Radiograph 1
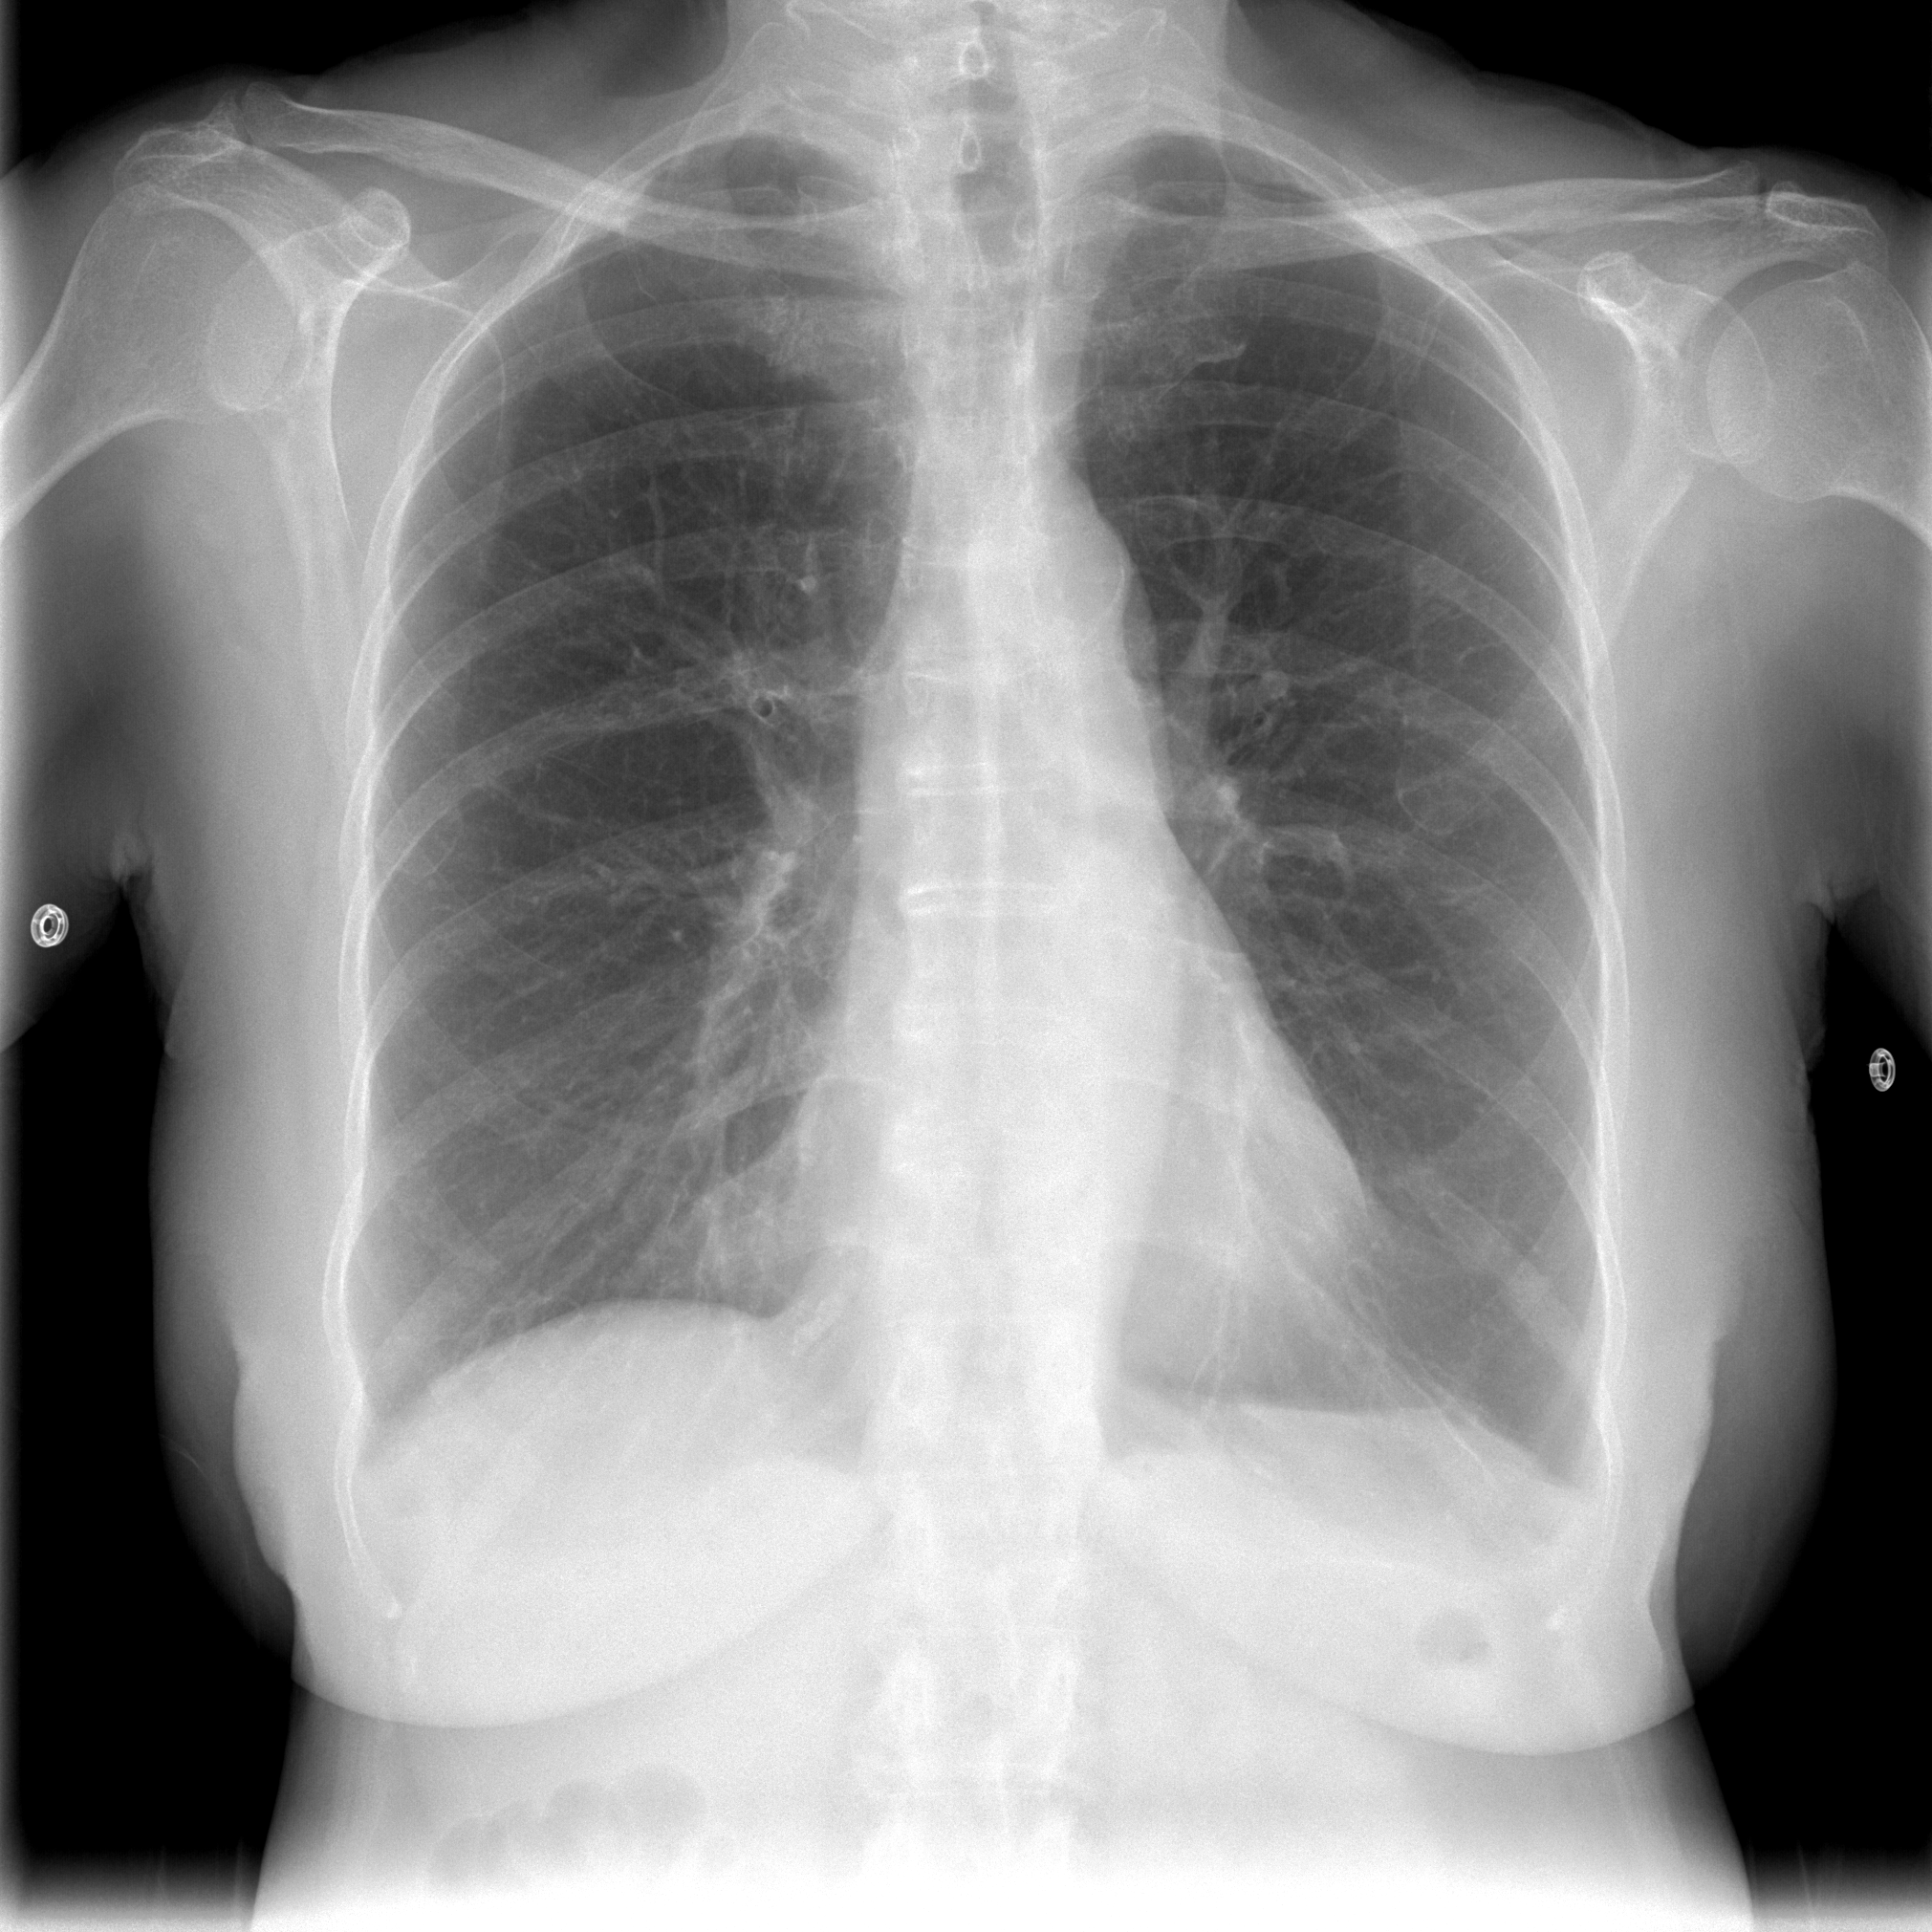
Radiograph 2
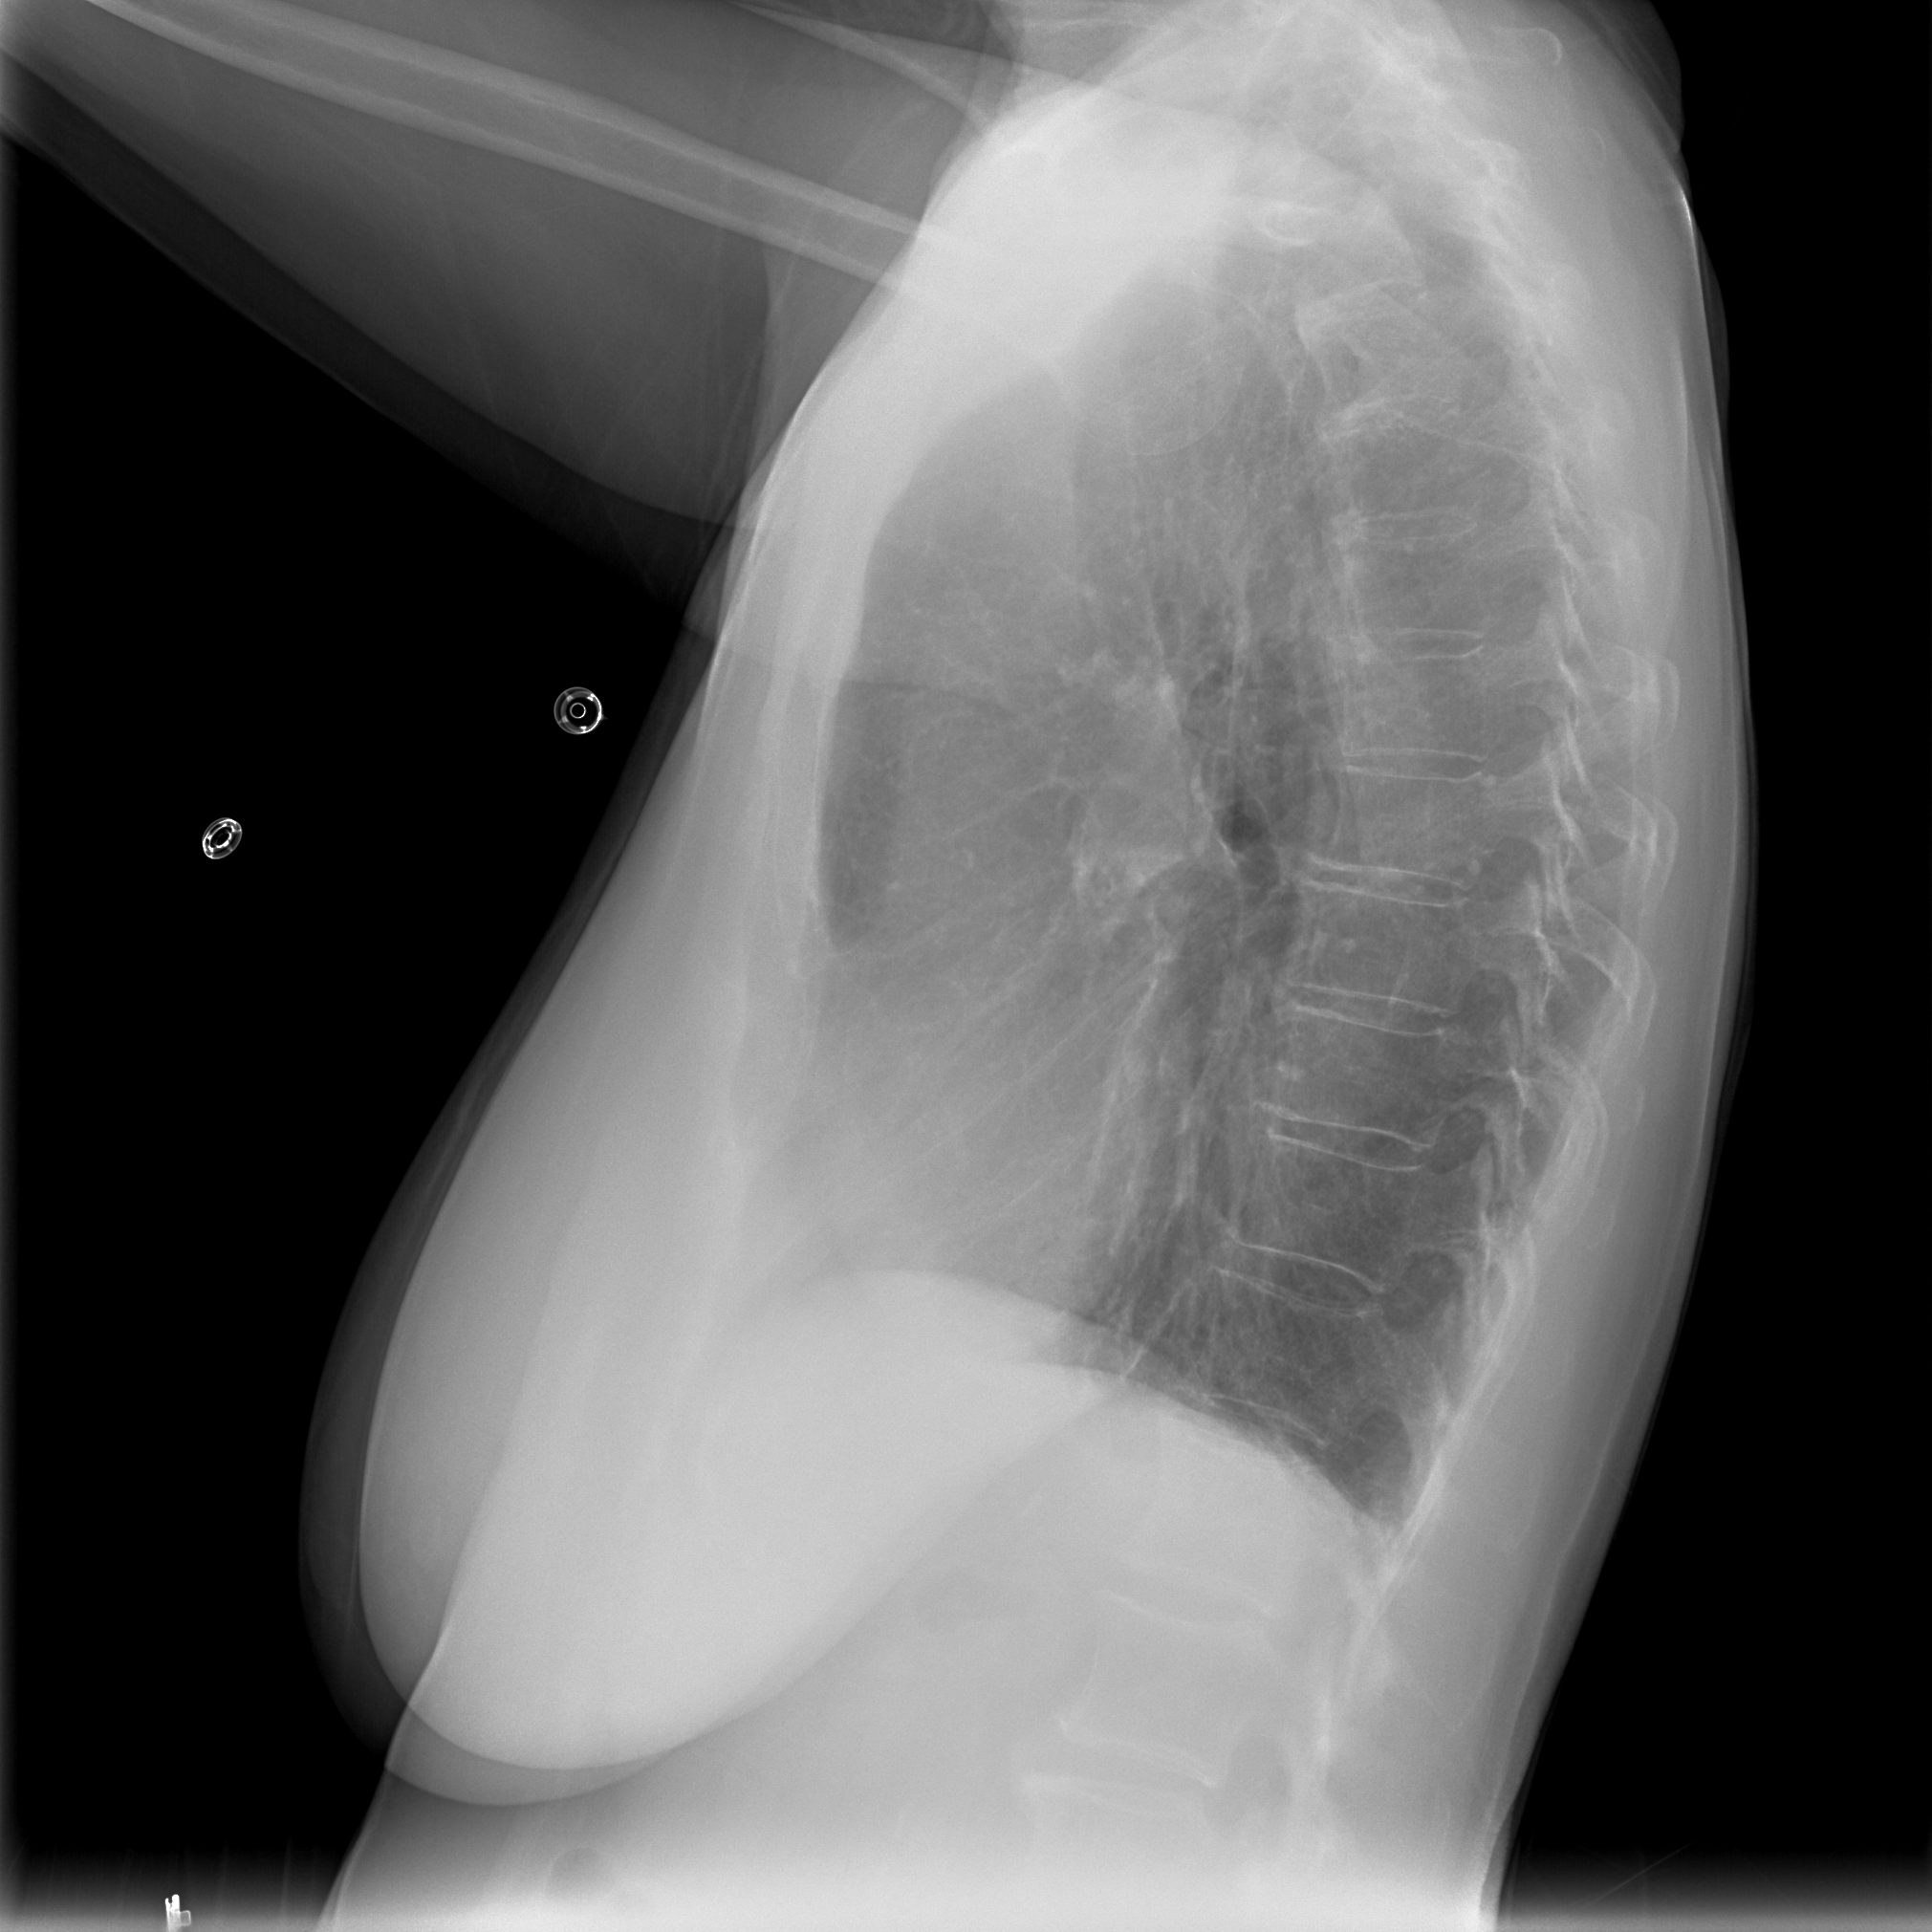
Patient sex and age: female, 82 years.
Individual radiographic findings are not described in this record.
Chest X-ray, two images: PA (Radiograph 1), lateral (Radiograph 2).
Laboratory testing of a nasopharyngeal swab was positive for SARS-CoV-2.
At least one radiological finding was recorded.